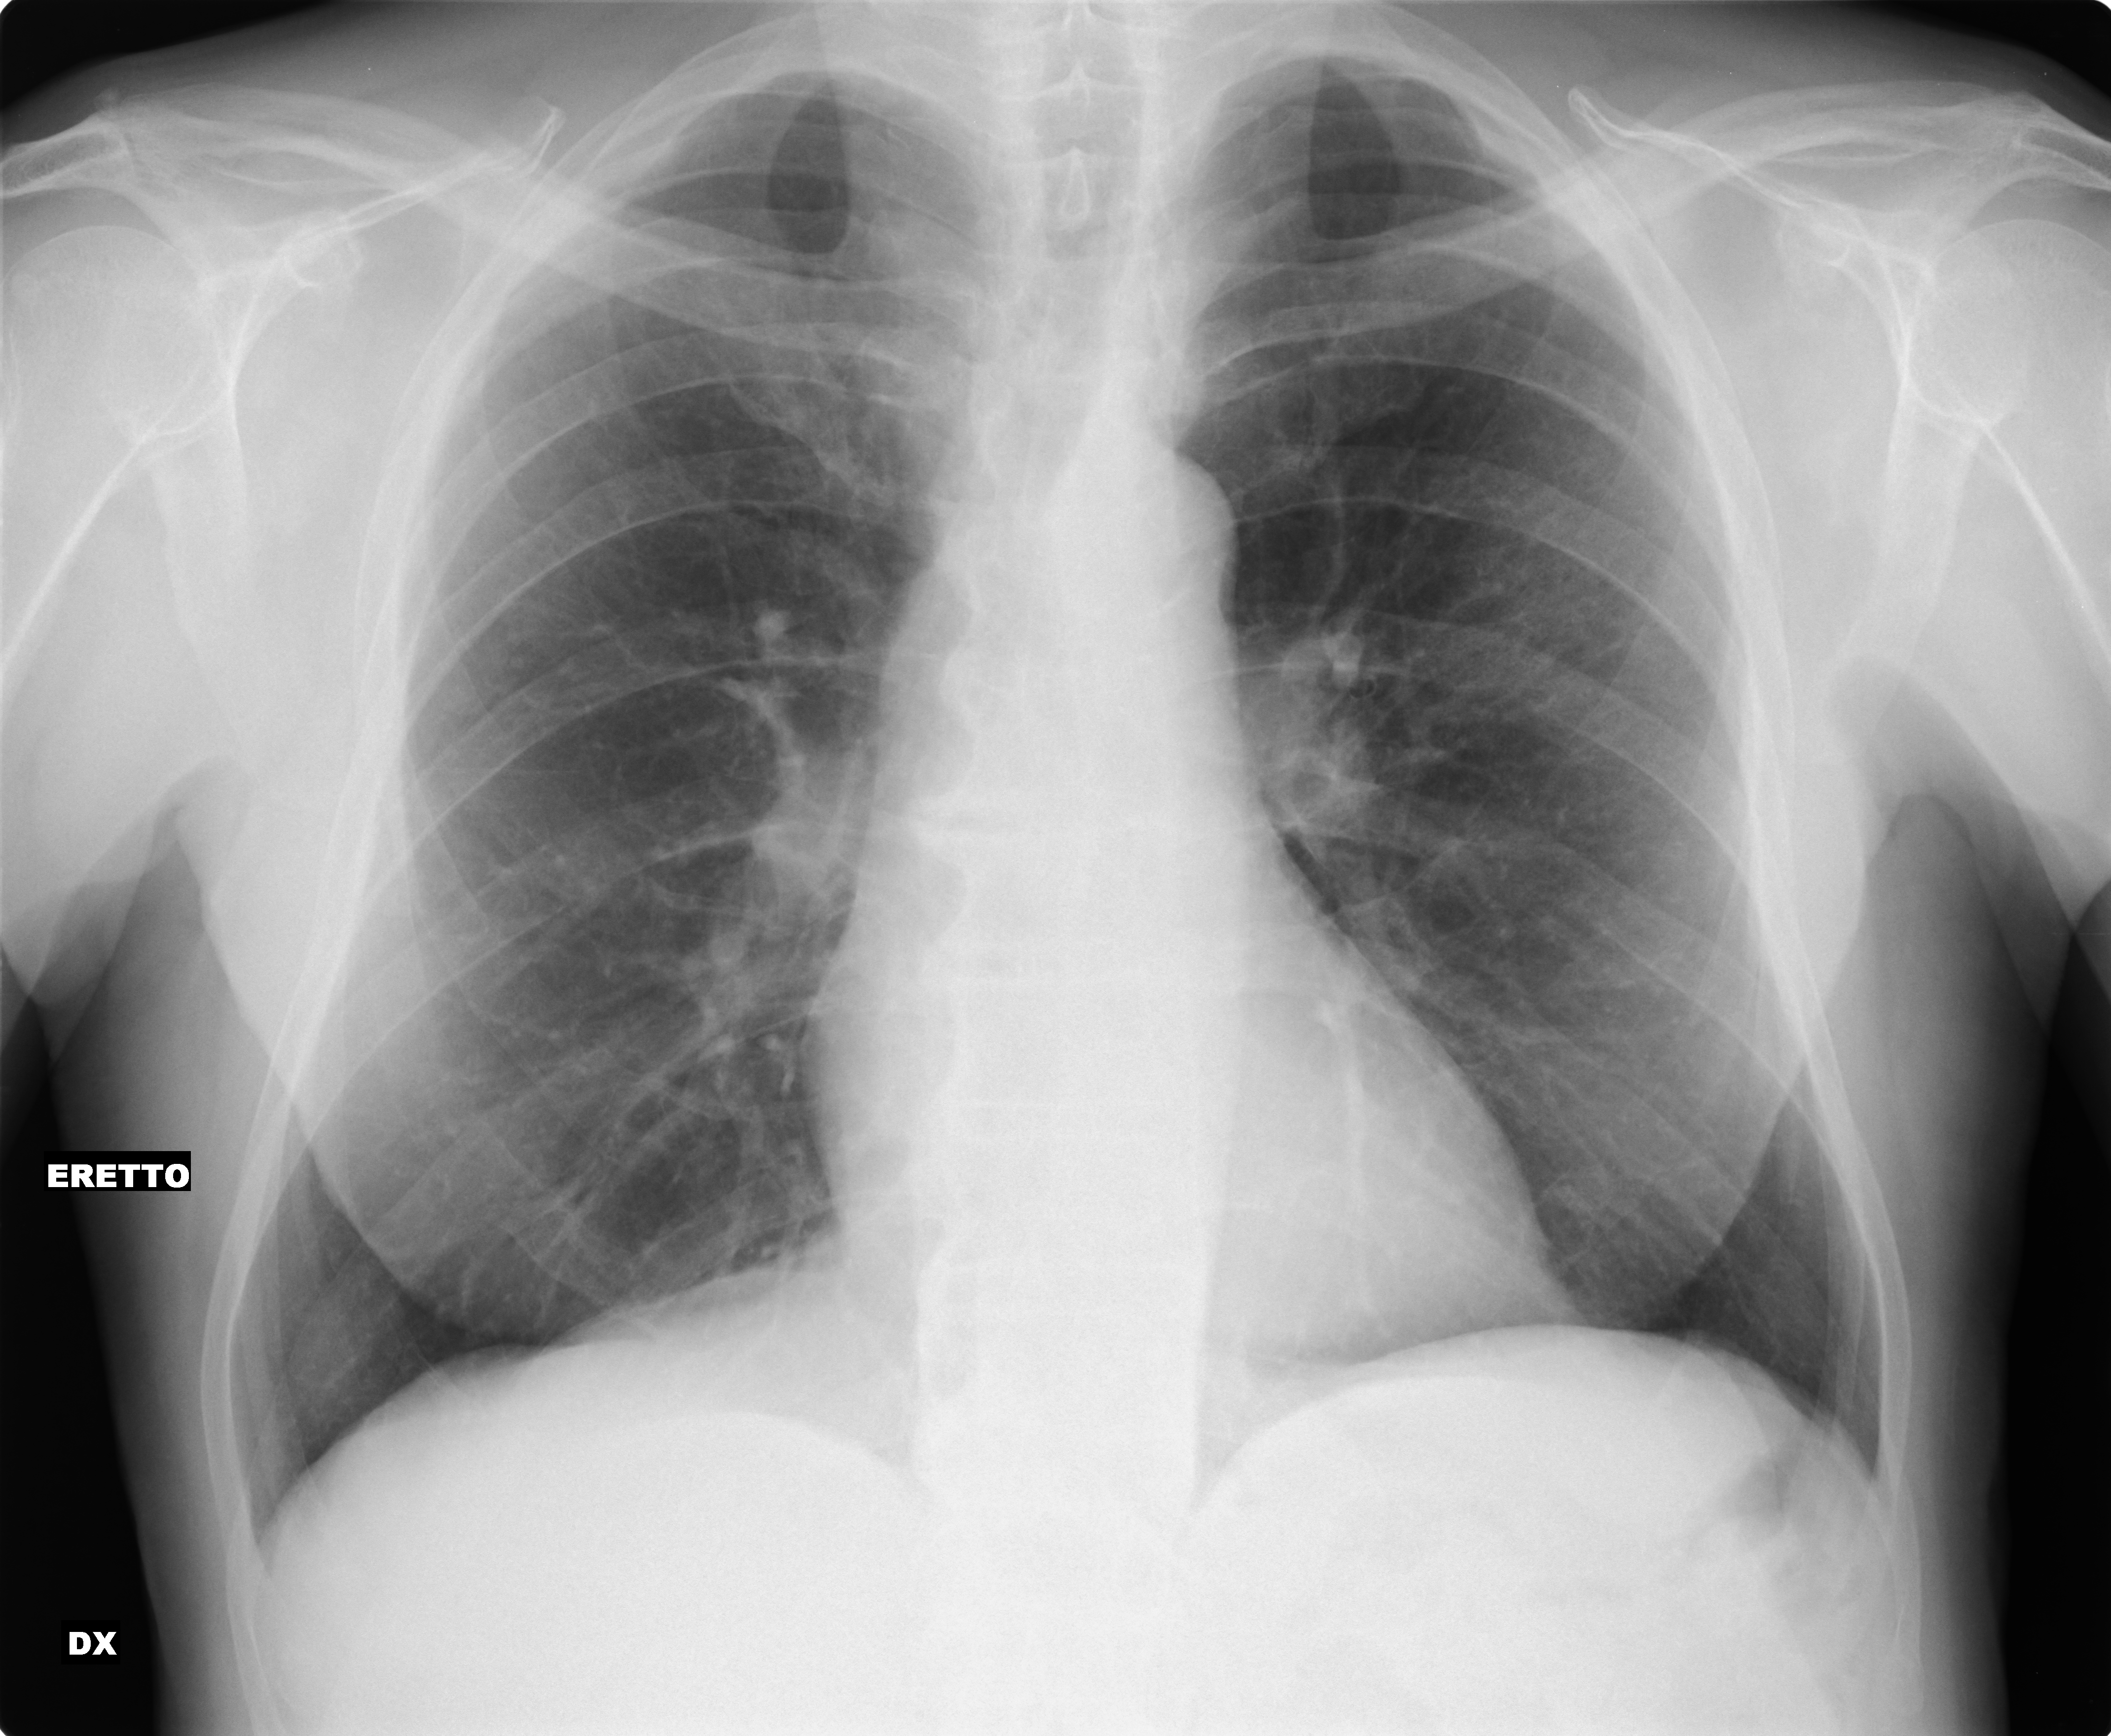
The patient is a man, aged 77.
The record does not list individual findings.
This is a radiograph of the chest.
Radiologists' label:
No apparent lung abnormality.
COVID-19 swab result:
Positive.